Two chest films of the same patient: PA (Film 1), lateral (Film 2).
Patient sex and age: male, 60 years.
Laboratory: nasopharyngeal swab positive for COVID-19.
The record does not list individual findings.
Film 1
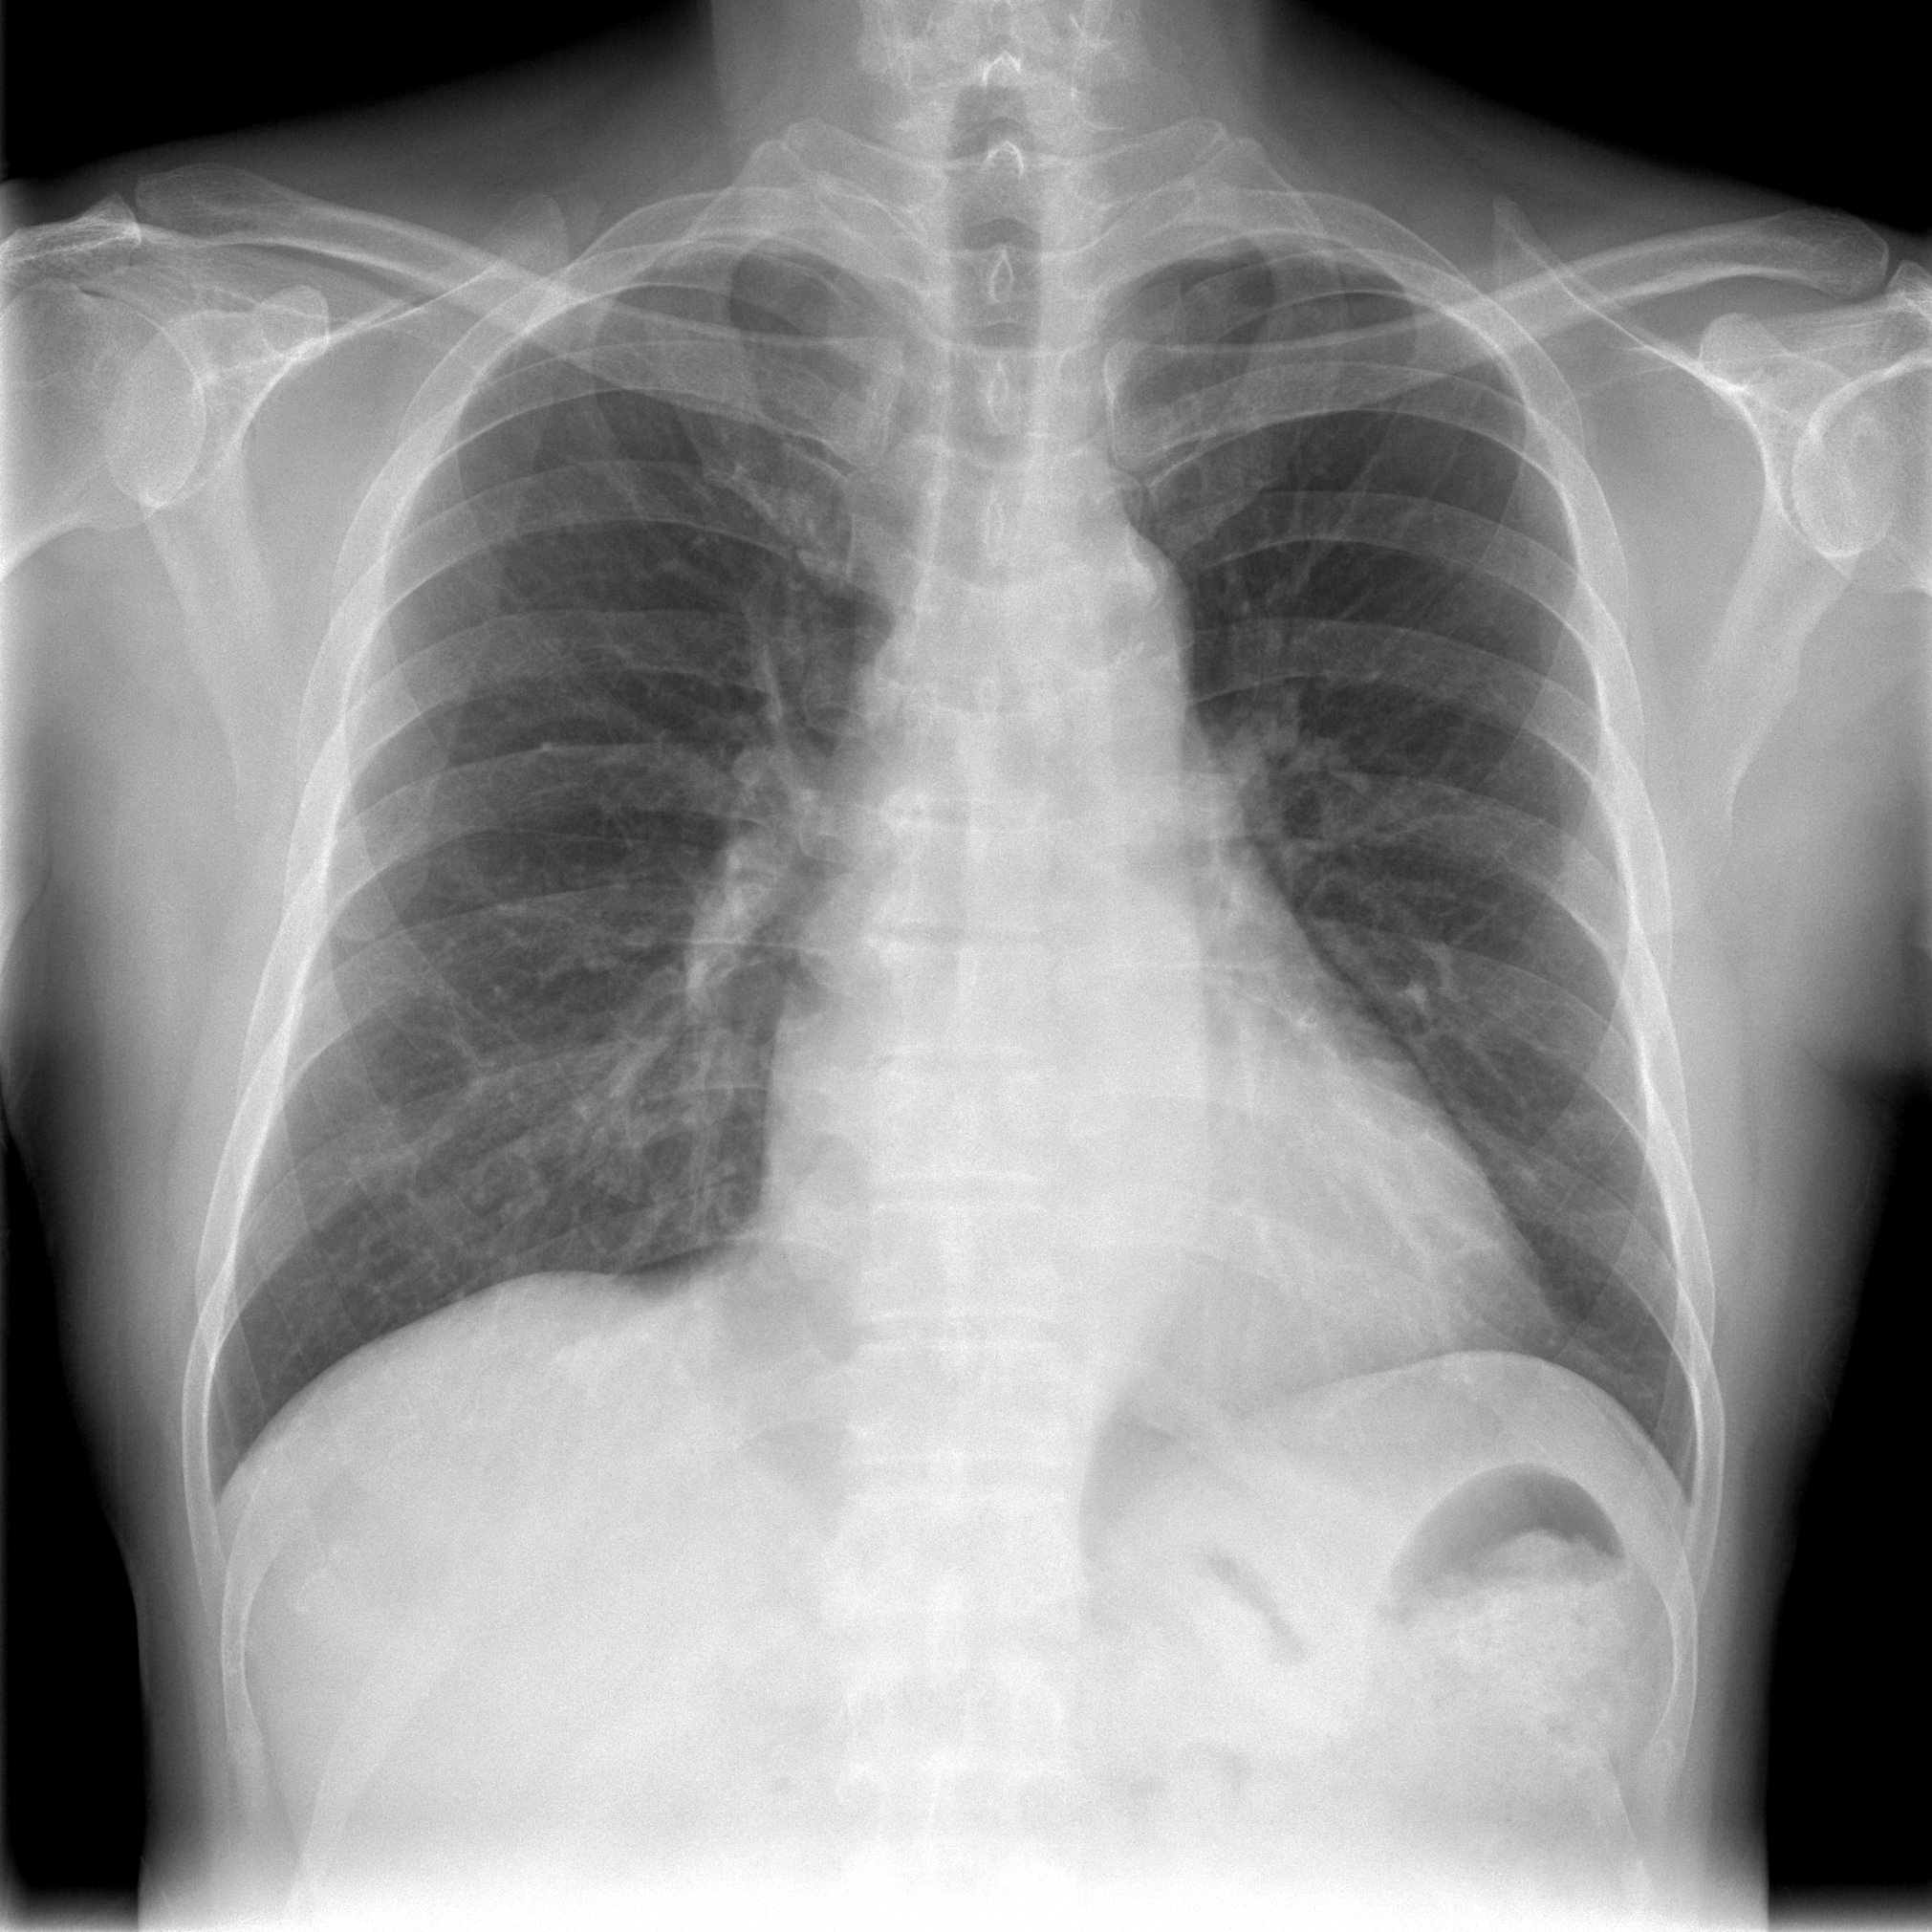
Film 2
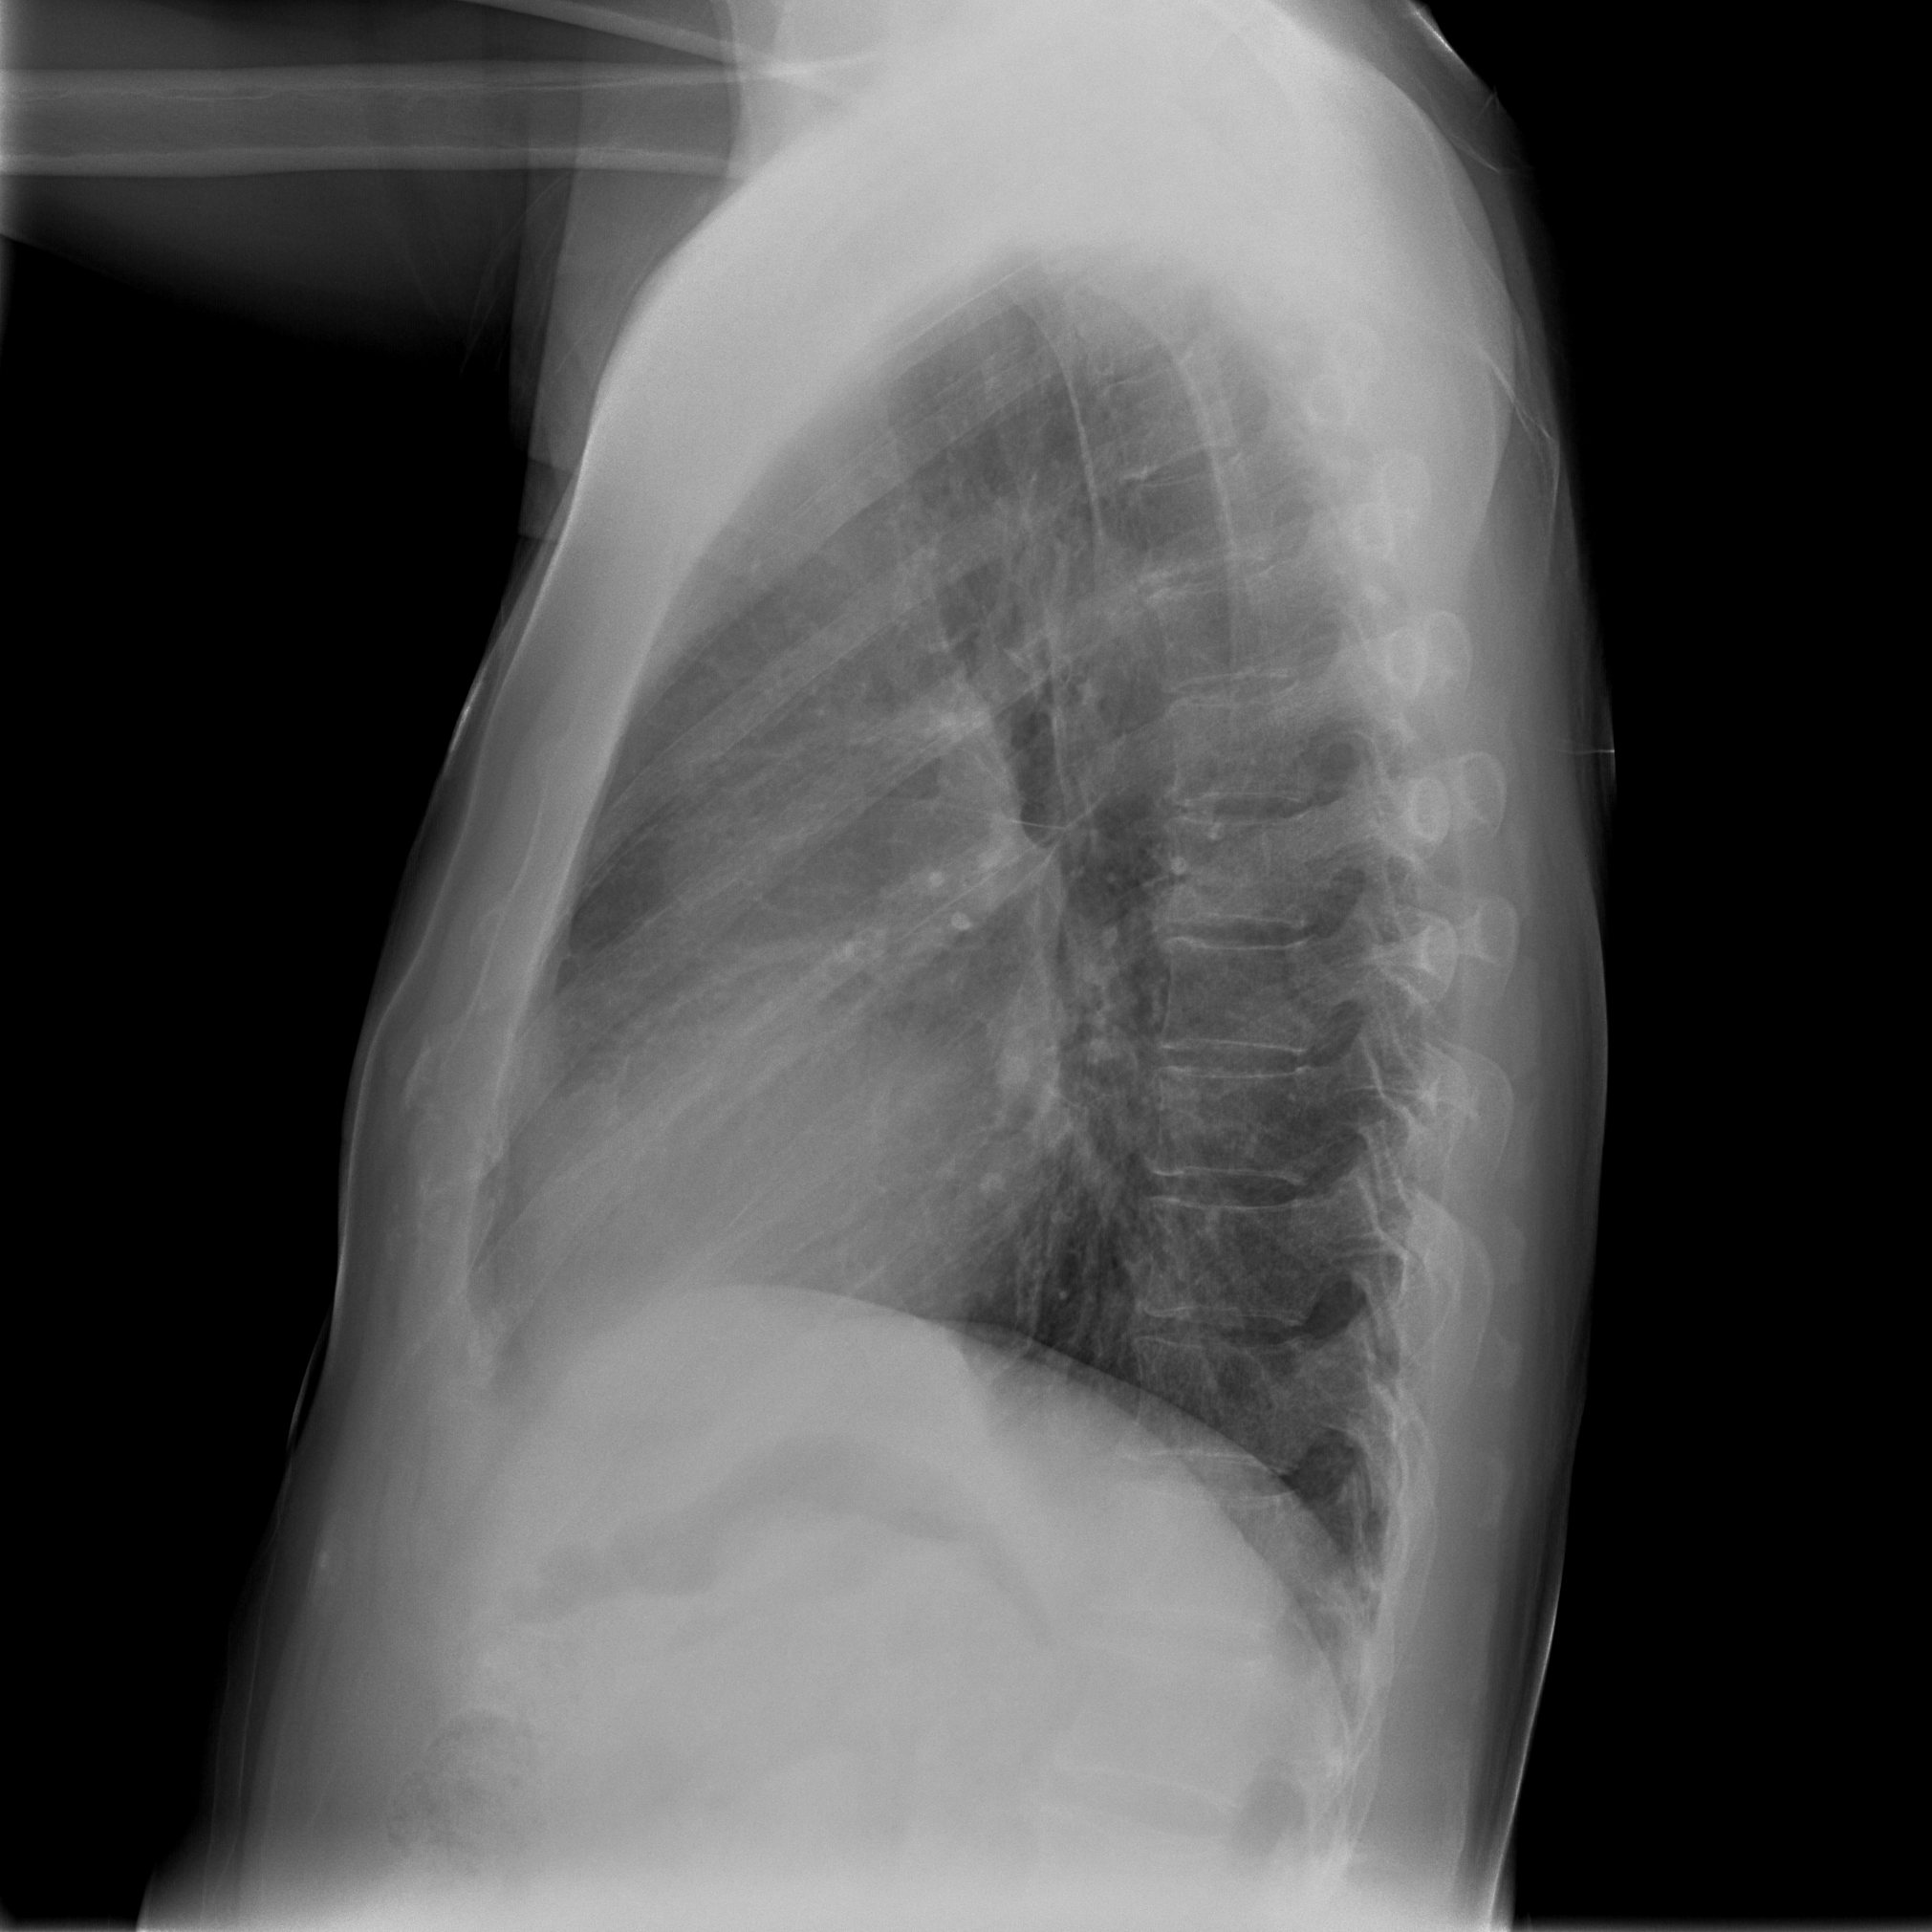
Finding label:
No apparent lung abnormality.